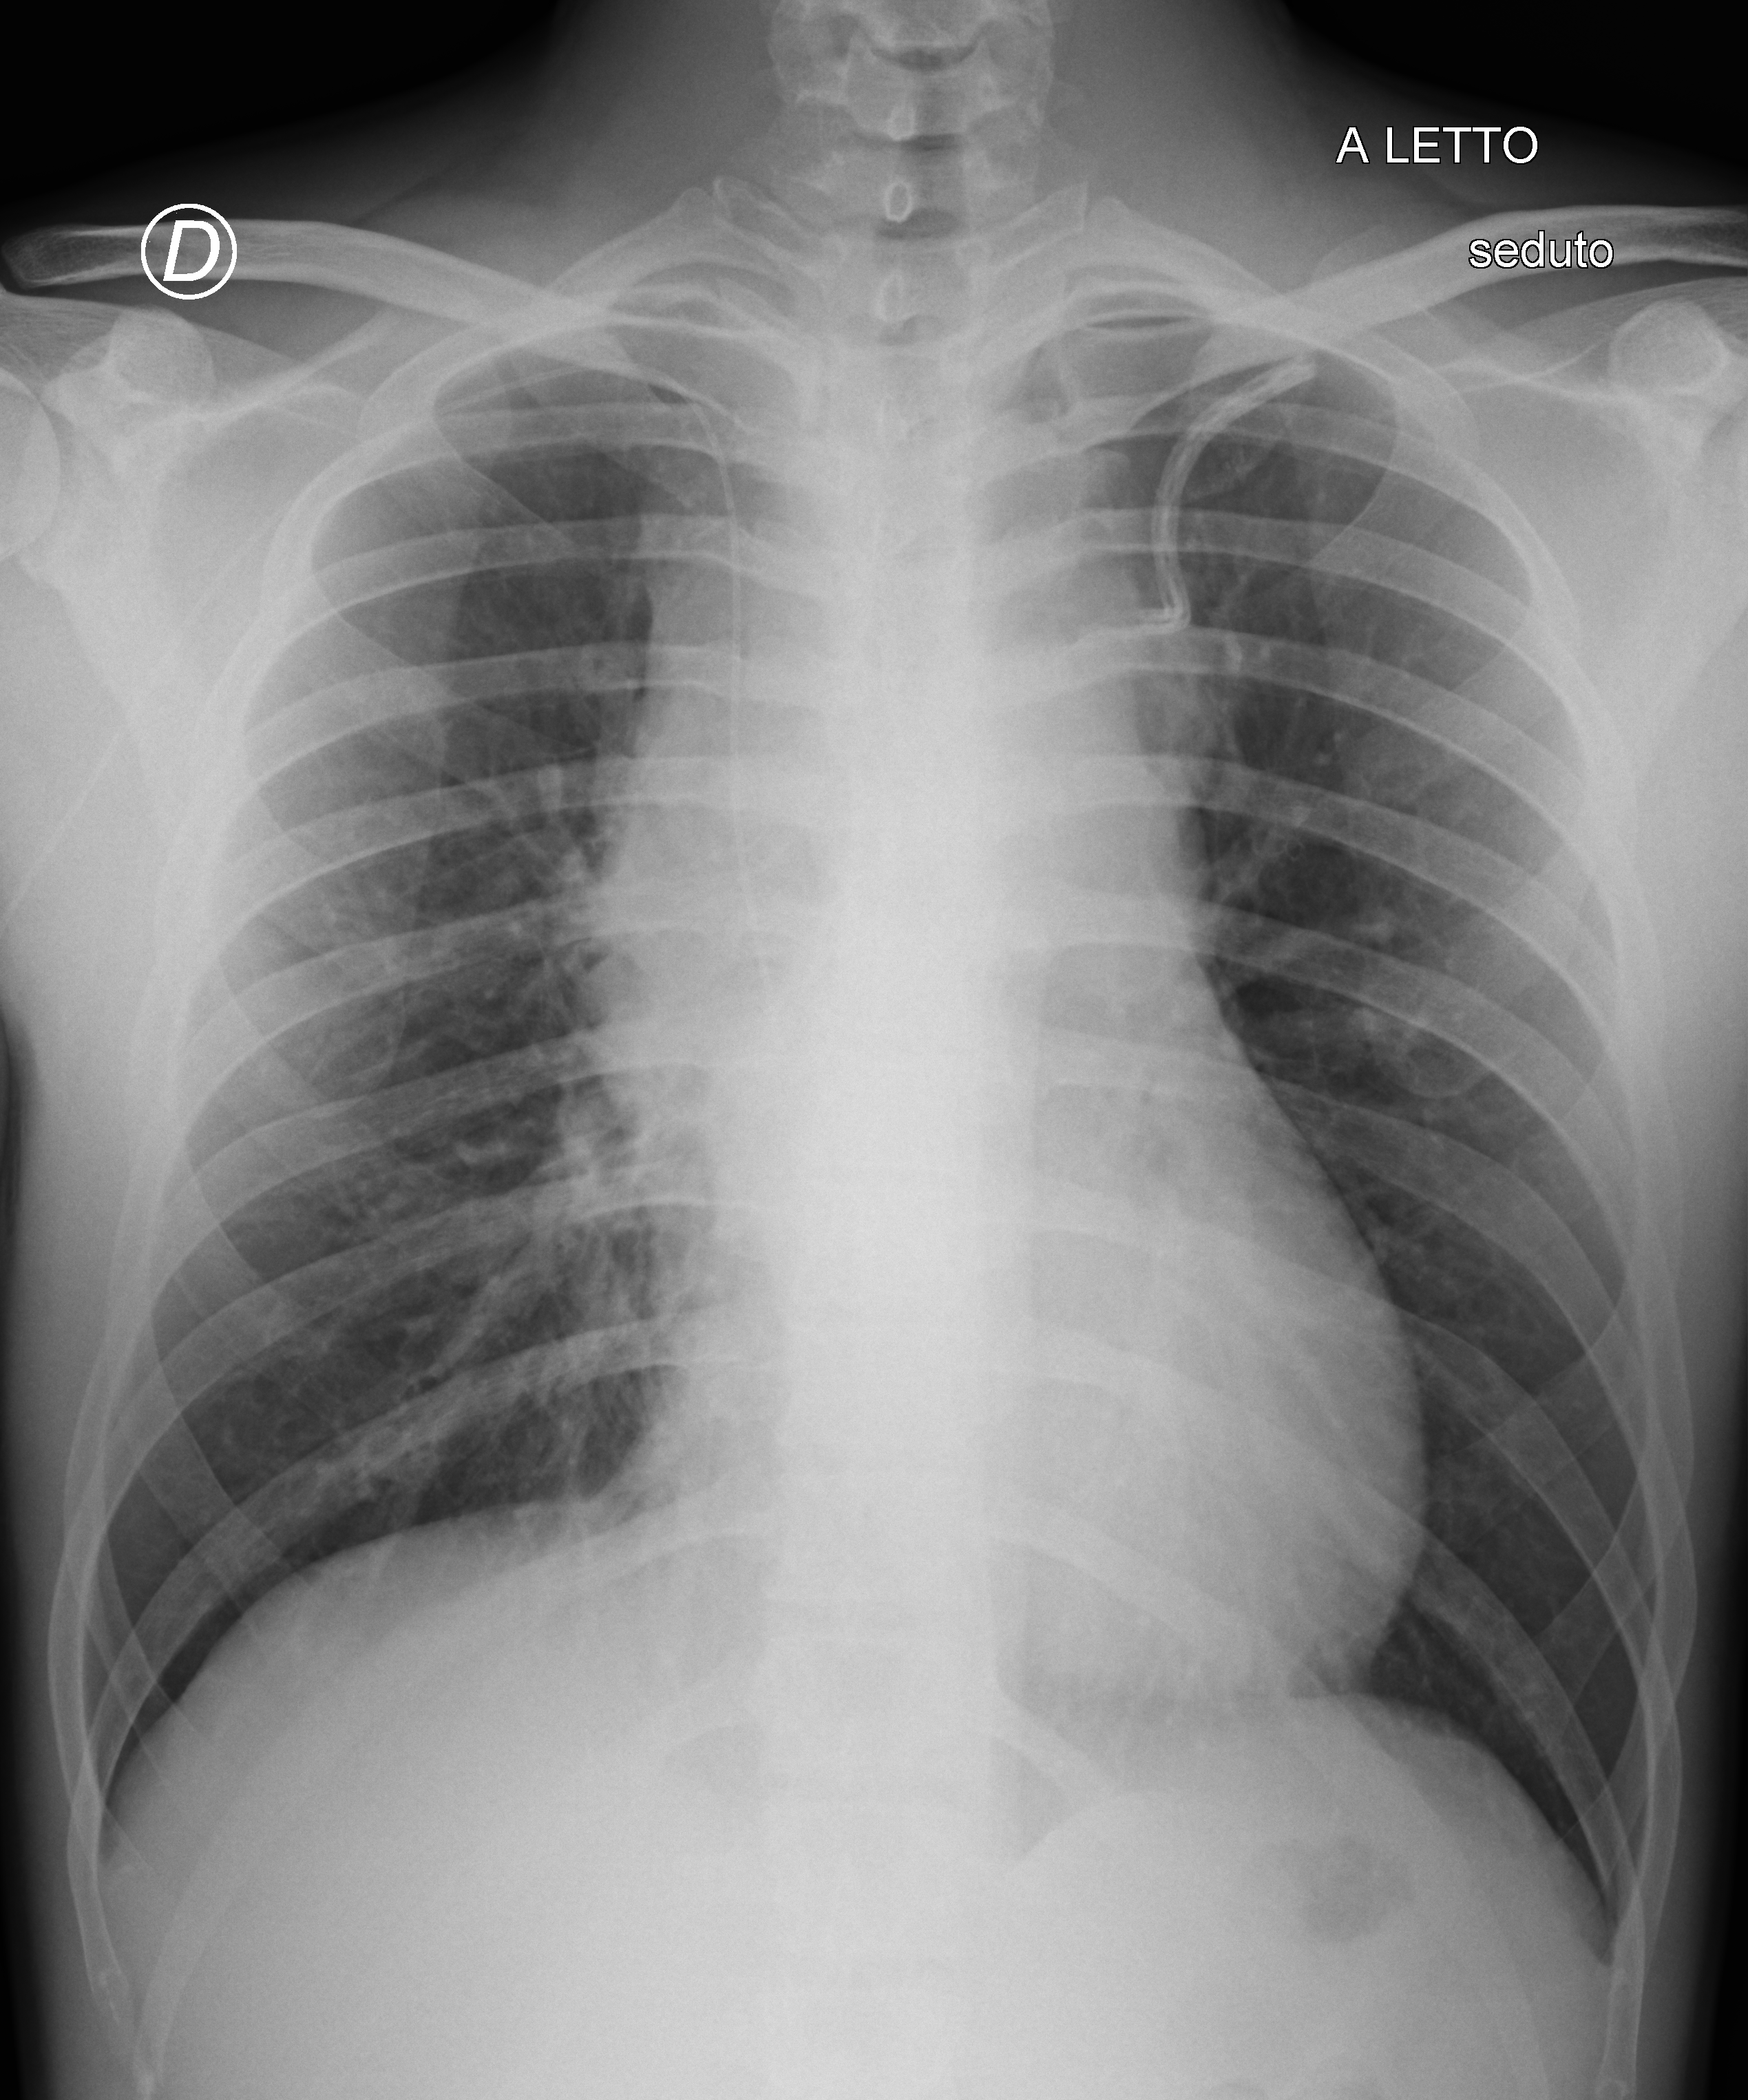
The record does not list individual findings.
This is a chest radiograph in the AP projection.
The patient's COVID-19 swab test came back negative.
No apparent lung abnormality was recorded.